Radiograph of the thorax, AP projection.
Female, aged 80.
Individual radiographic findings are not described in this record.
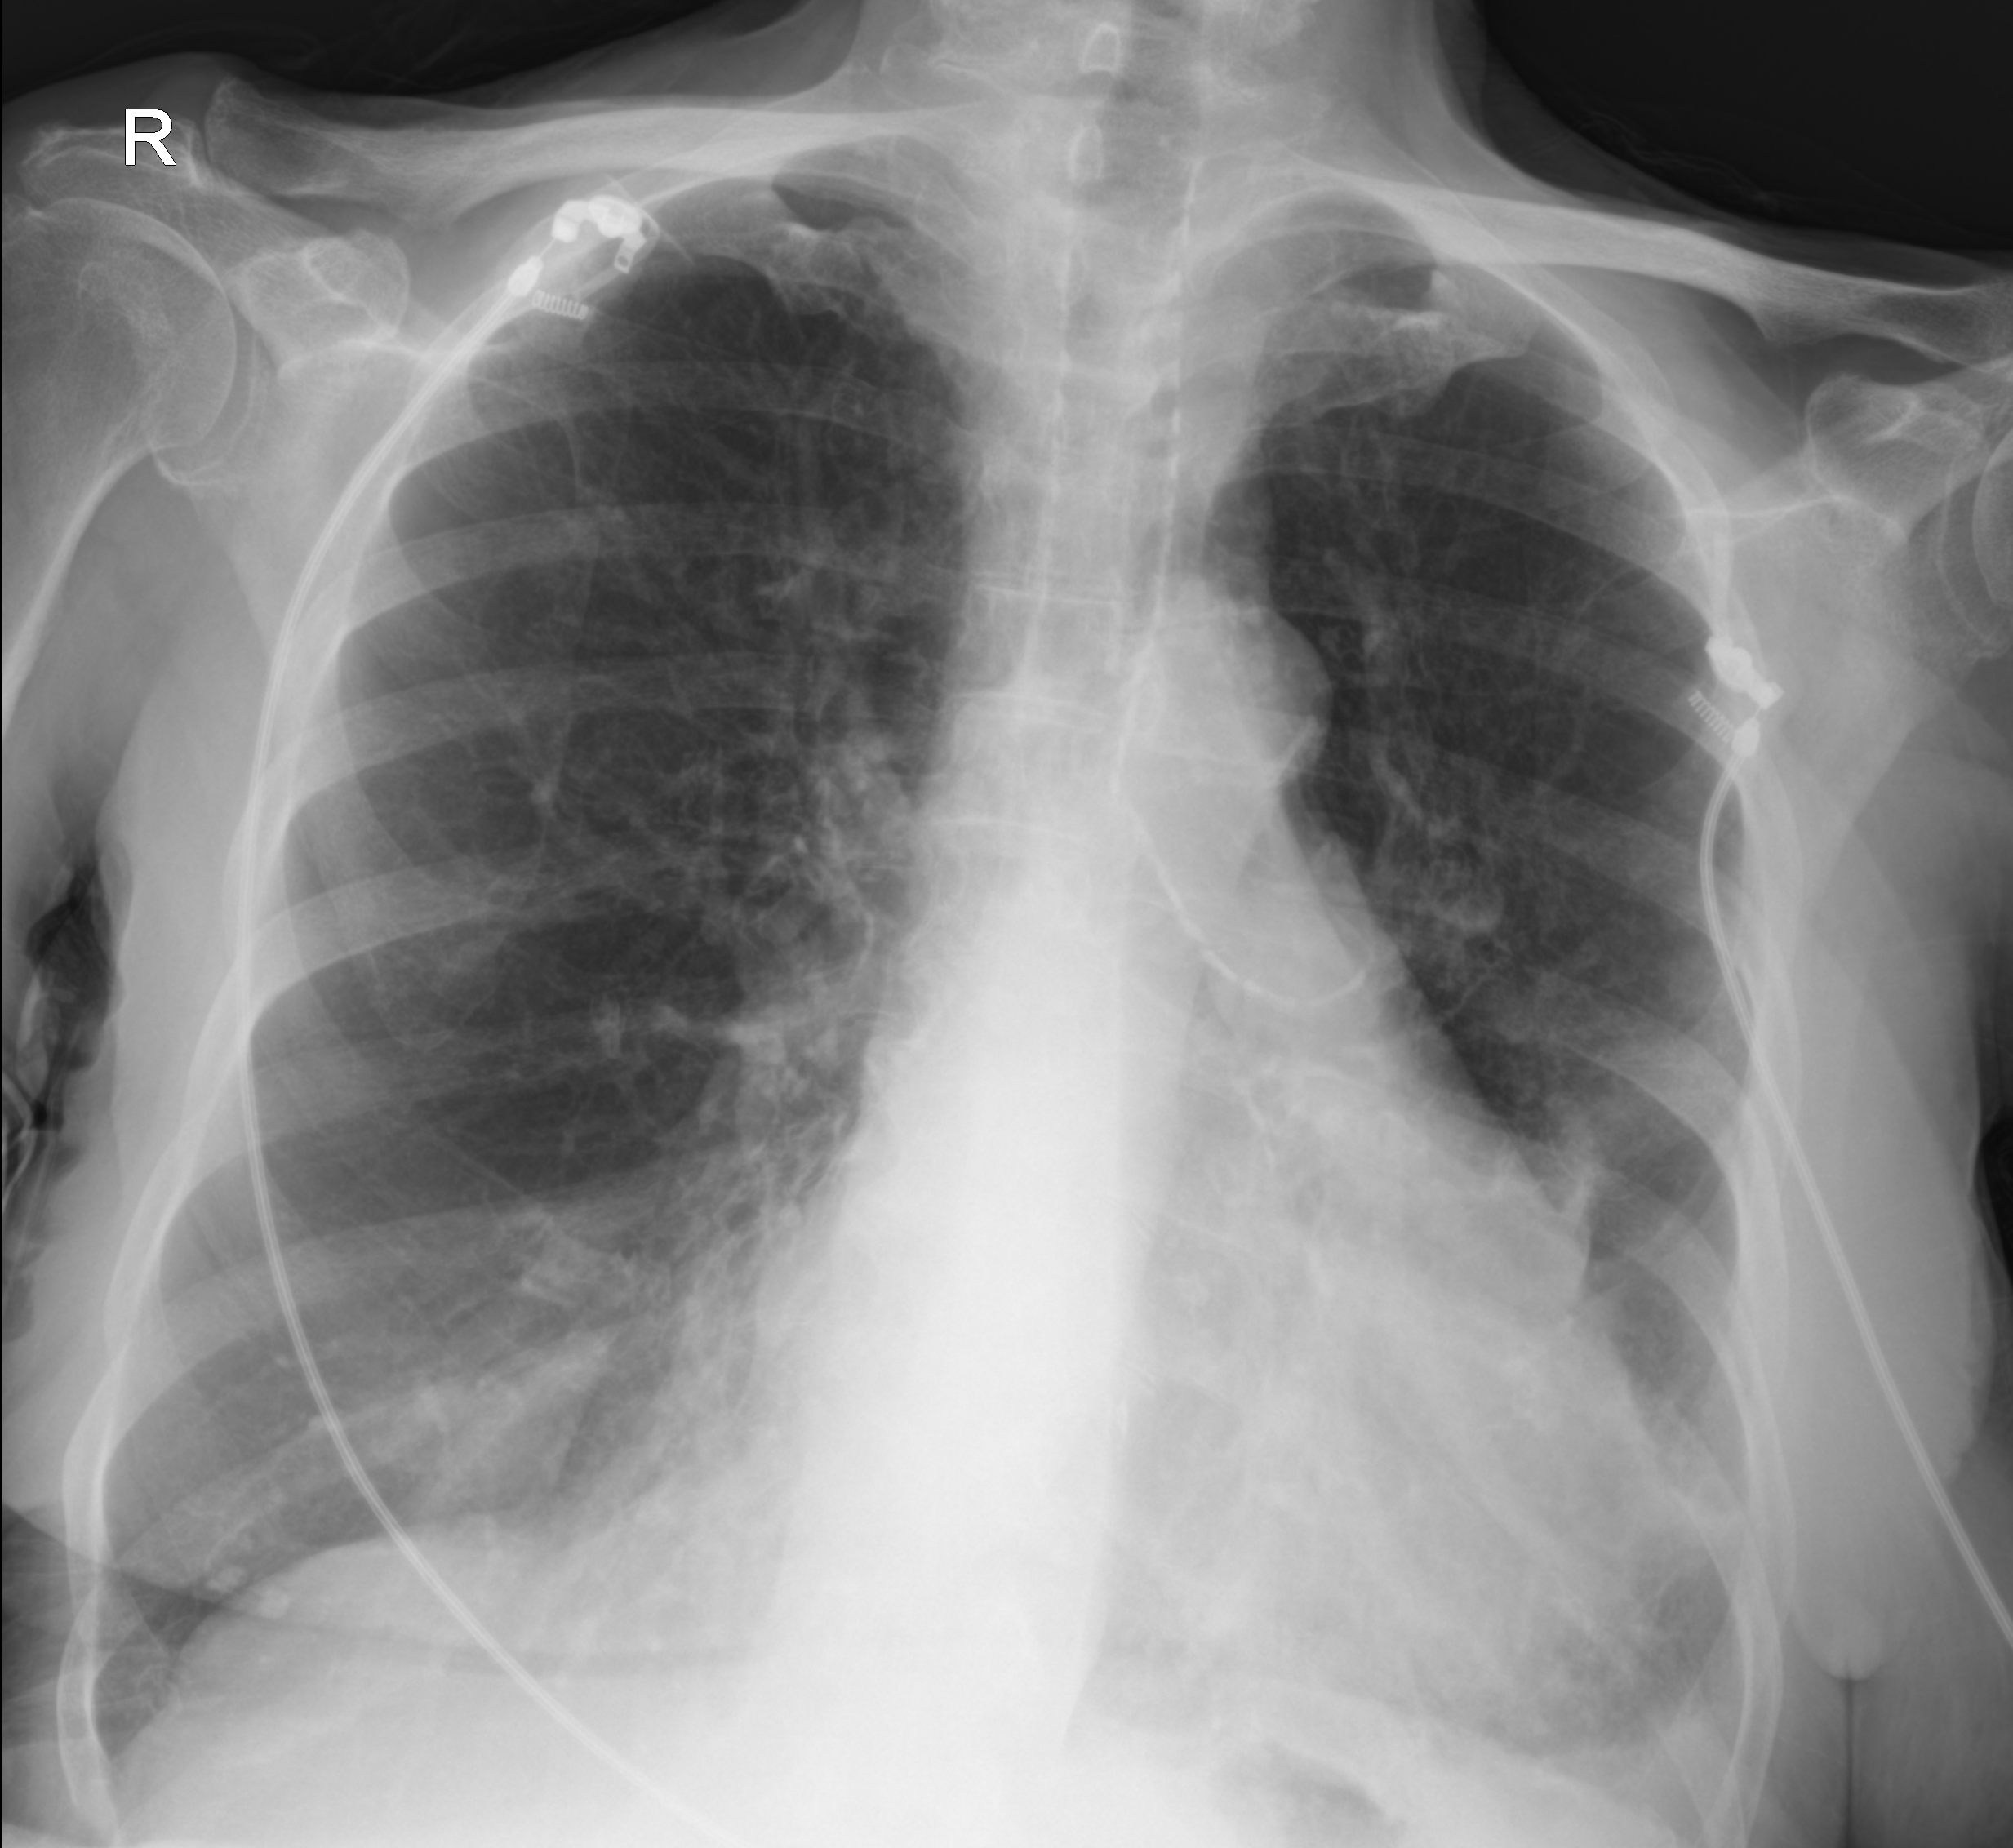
SARS-CoV-2 swab:
Positive.